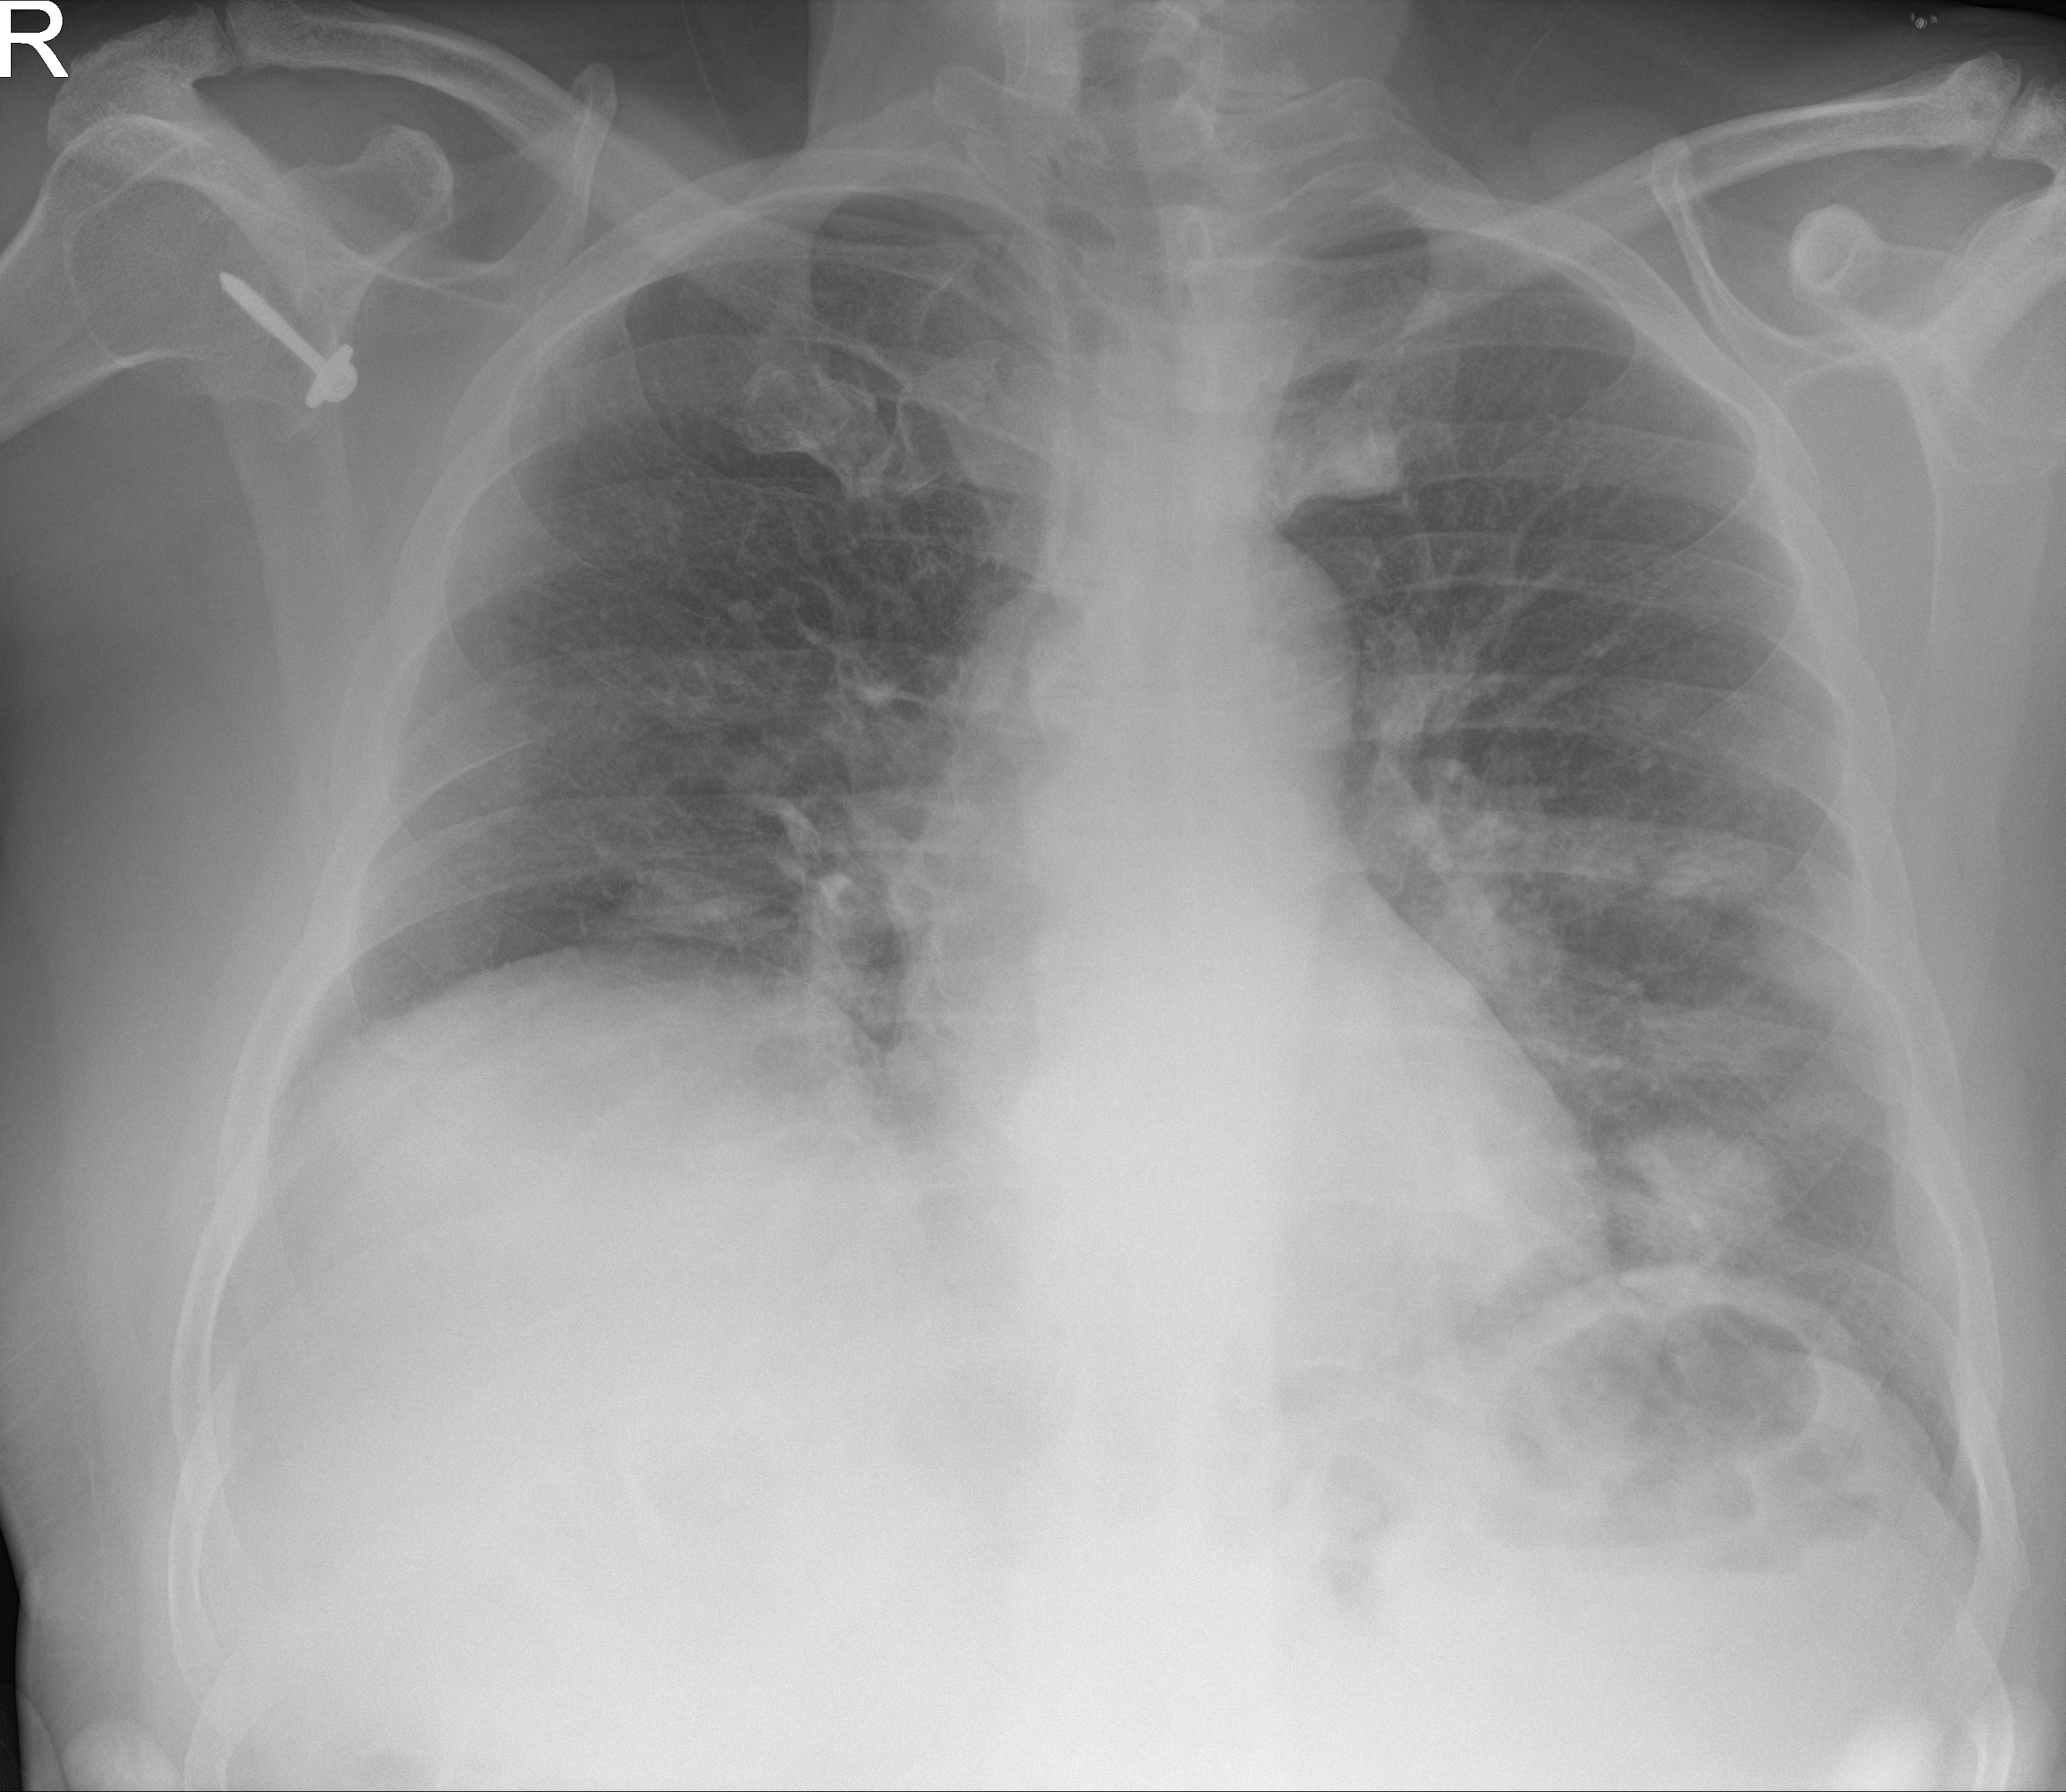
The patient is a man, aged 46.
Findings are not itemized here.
Chest radiograph.
The patient tested positive for COVID-19 on a nasopharyngeal swab.